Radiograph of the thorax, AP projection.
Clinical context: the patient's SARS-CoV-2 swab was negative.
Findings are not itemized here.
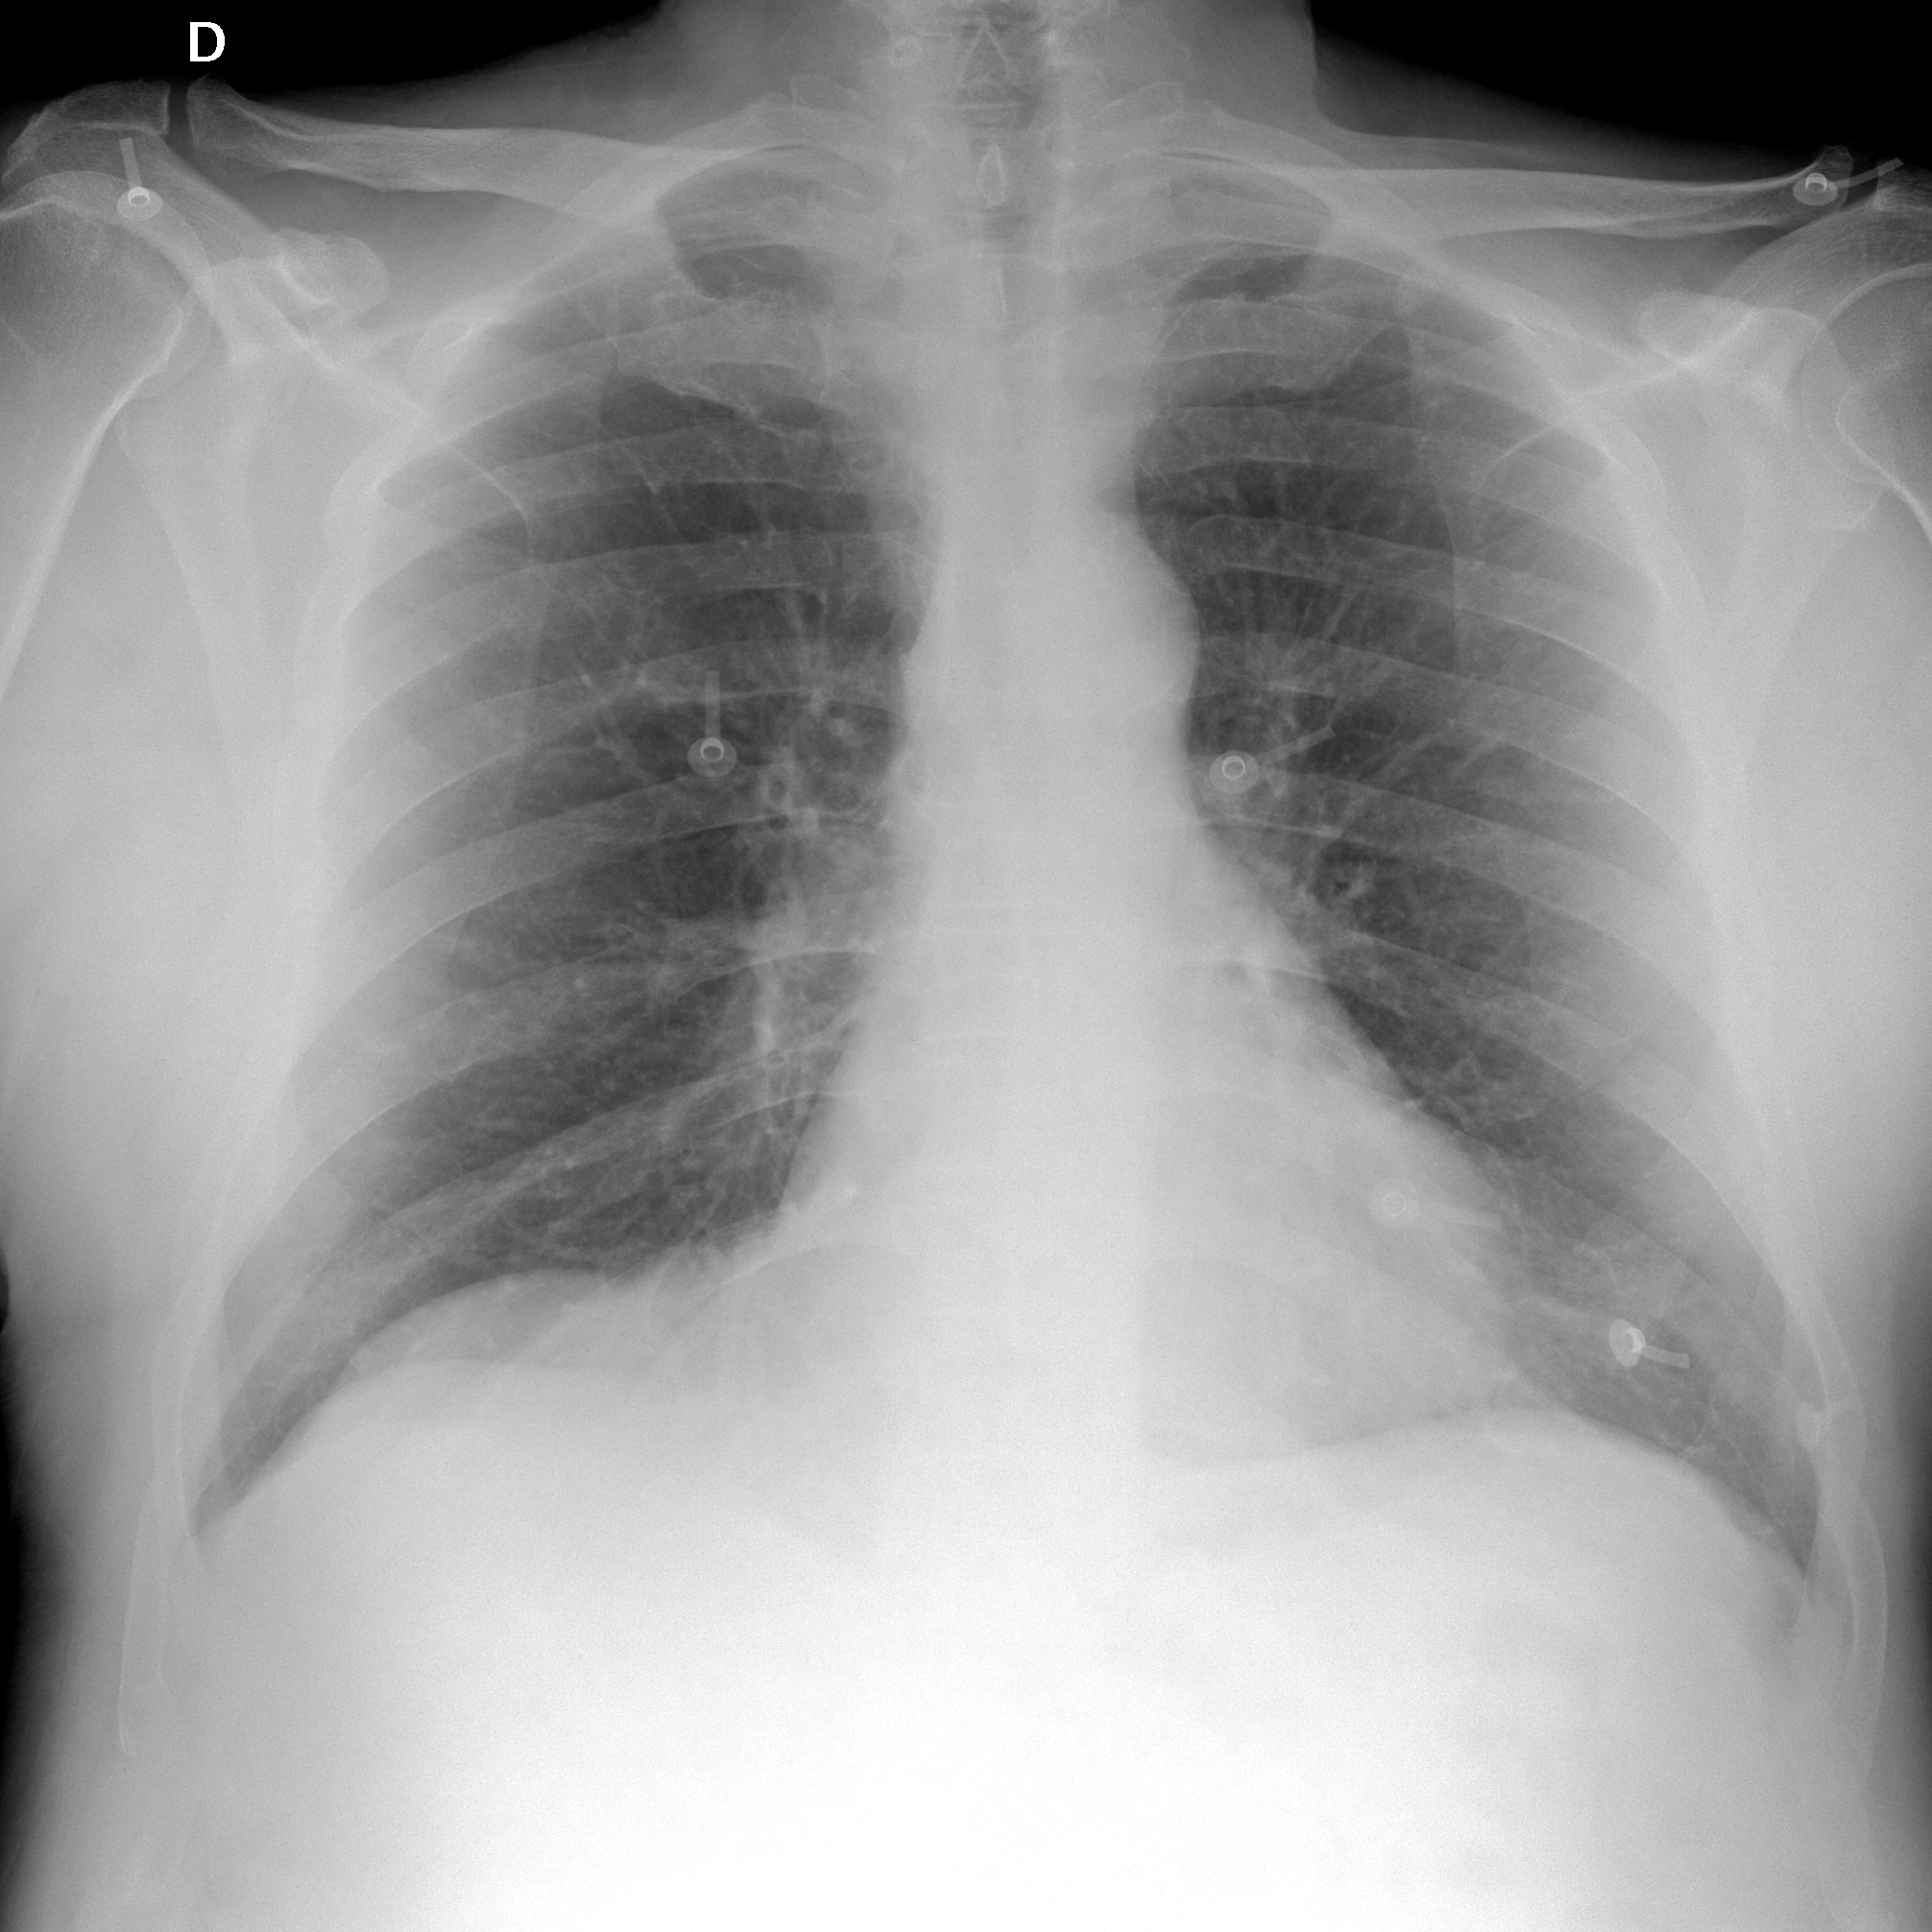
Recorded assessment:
Abnormal finding present.